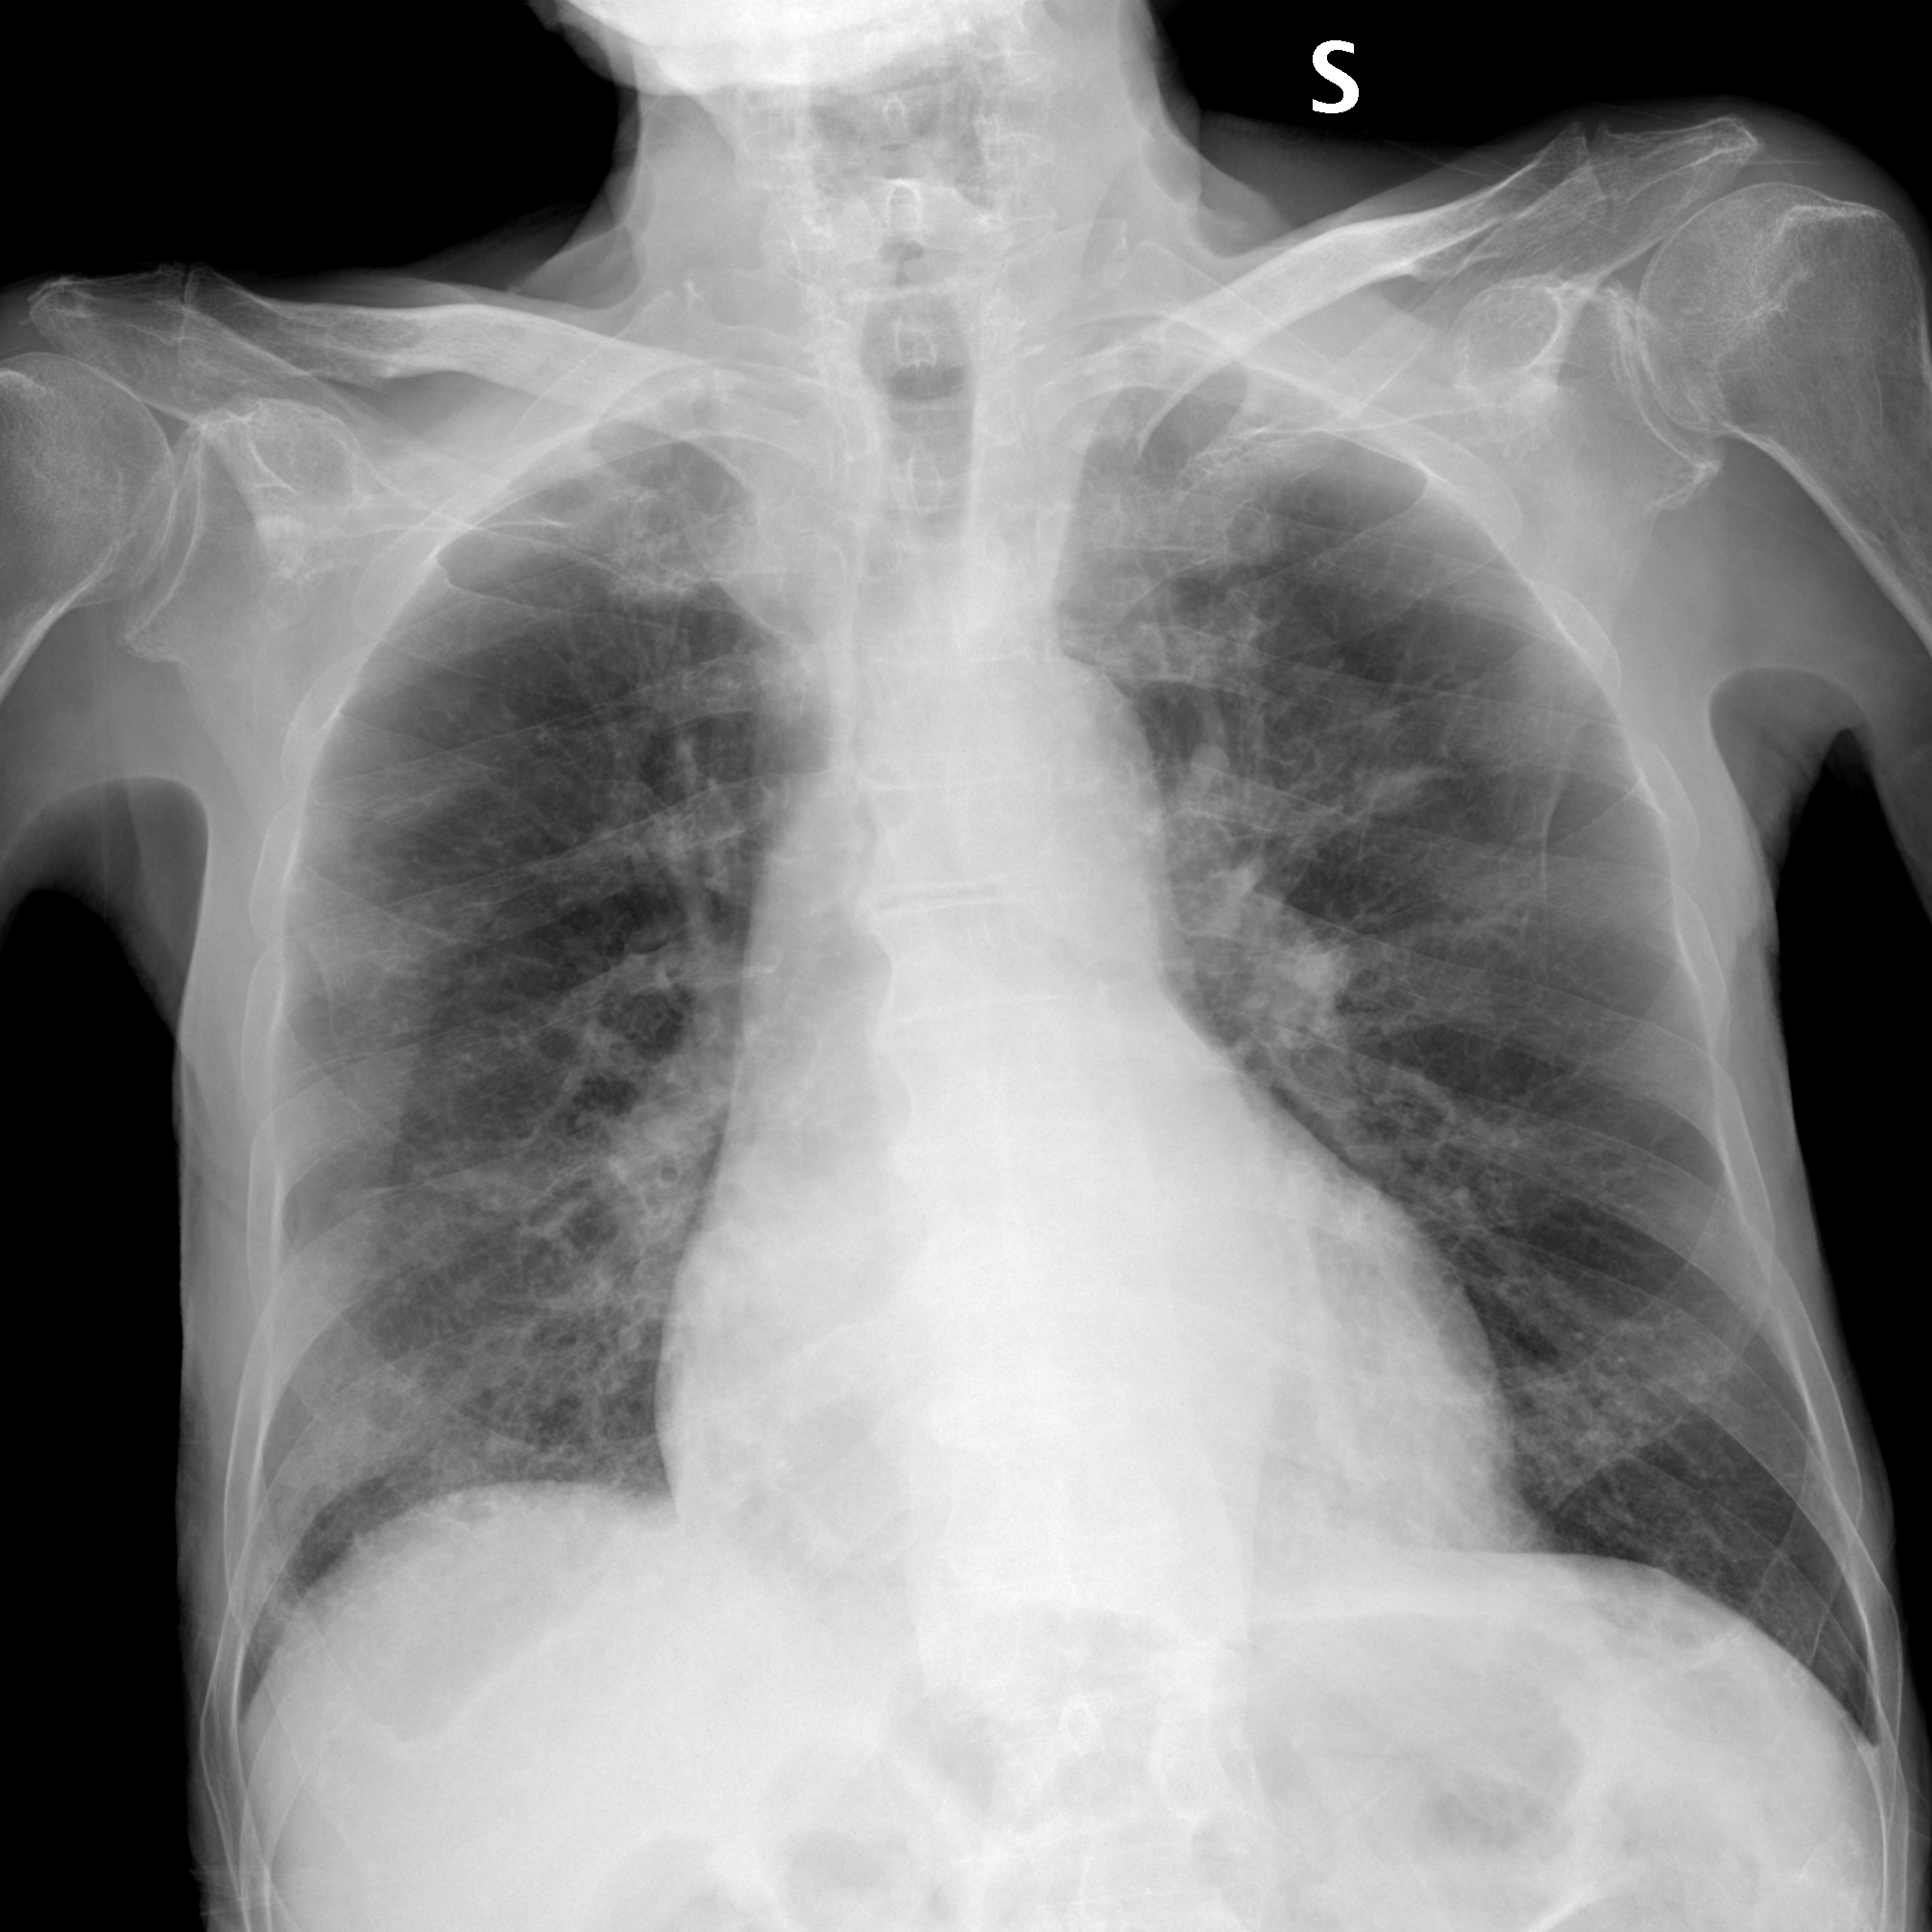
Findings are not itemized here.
CXR, anteroposterior (AP).
LABORATORY (SARS-CoV-2, nasopharyngeal swab):
Positive.